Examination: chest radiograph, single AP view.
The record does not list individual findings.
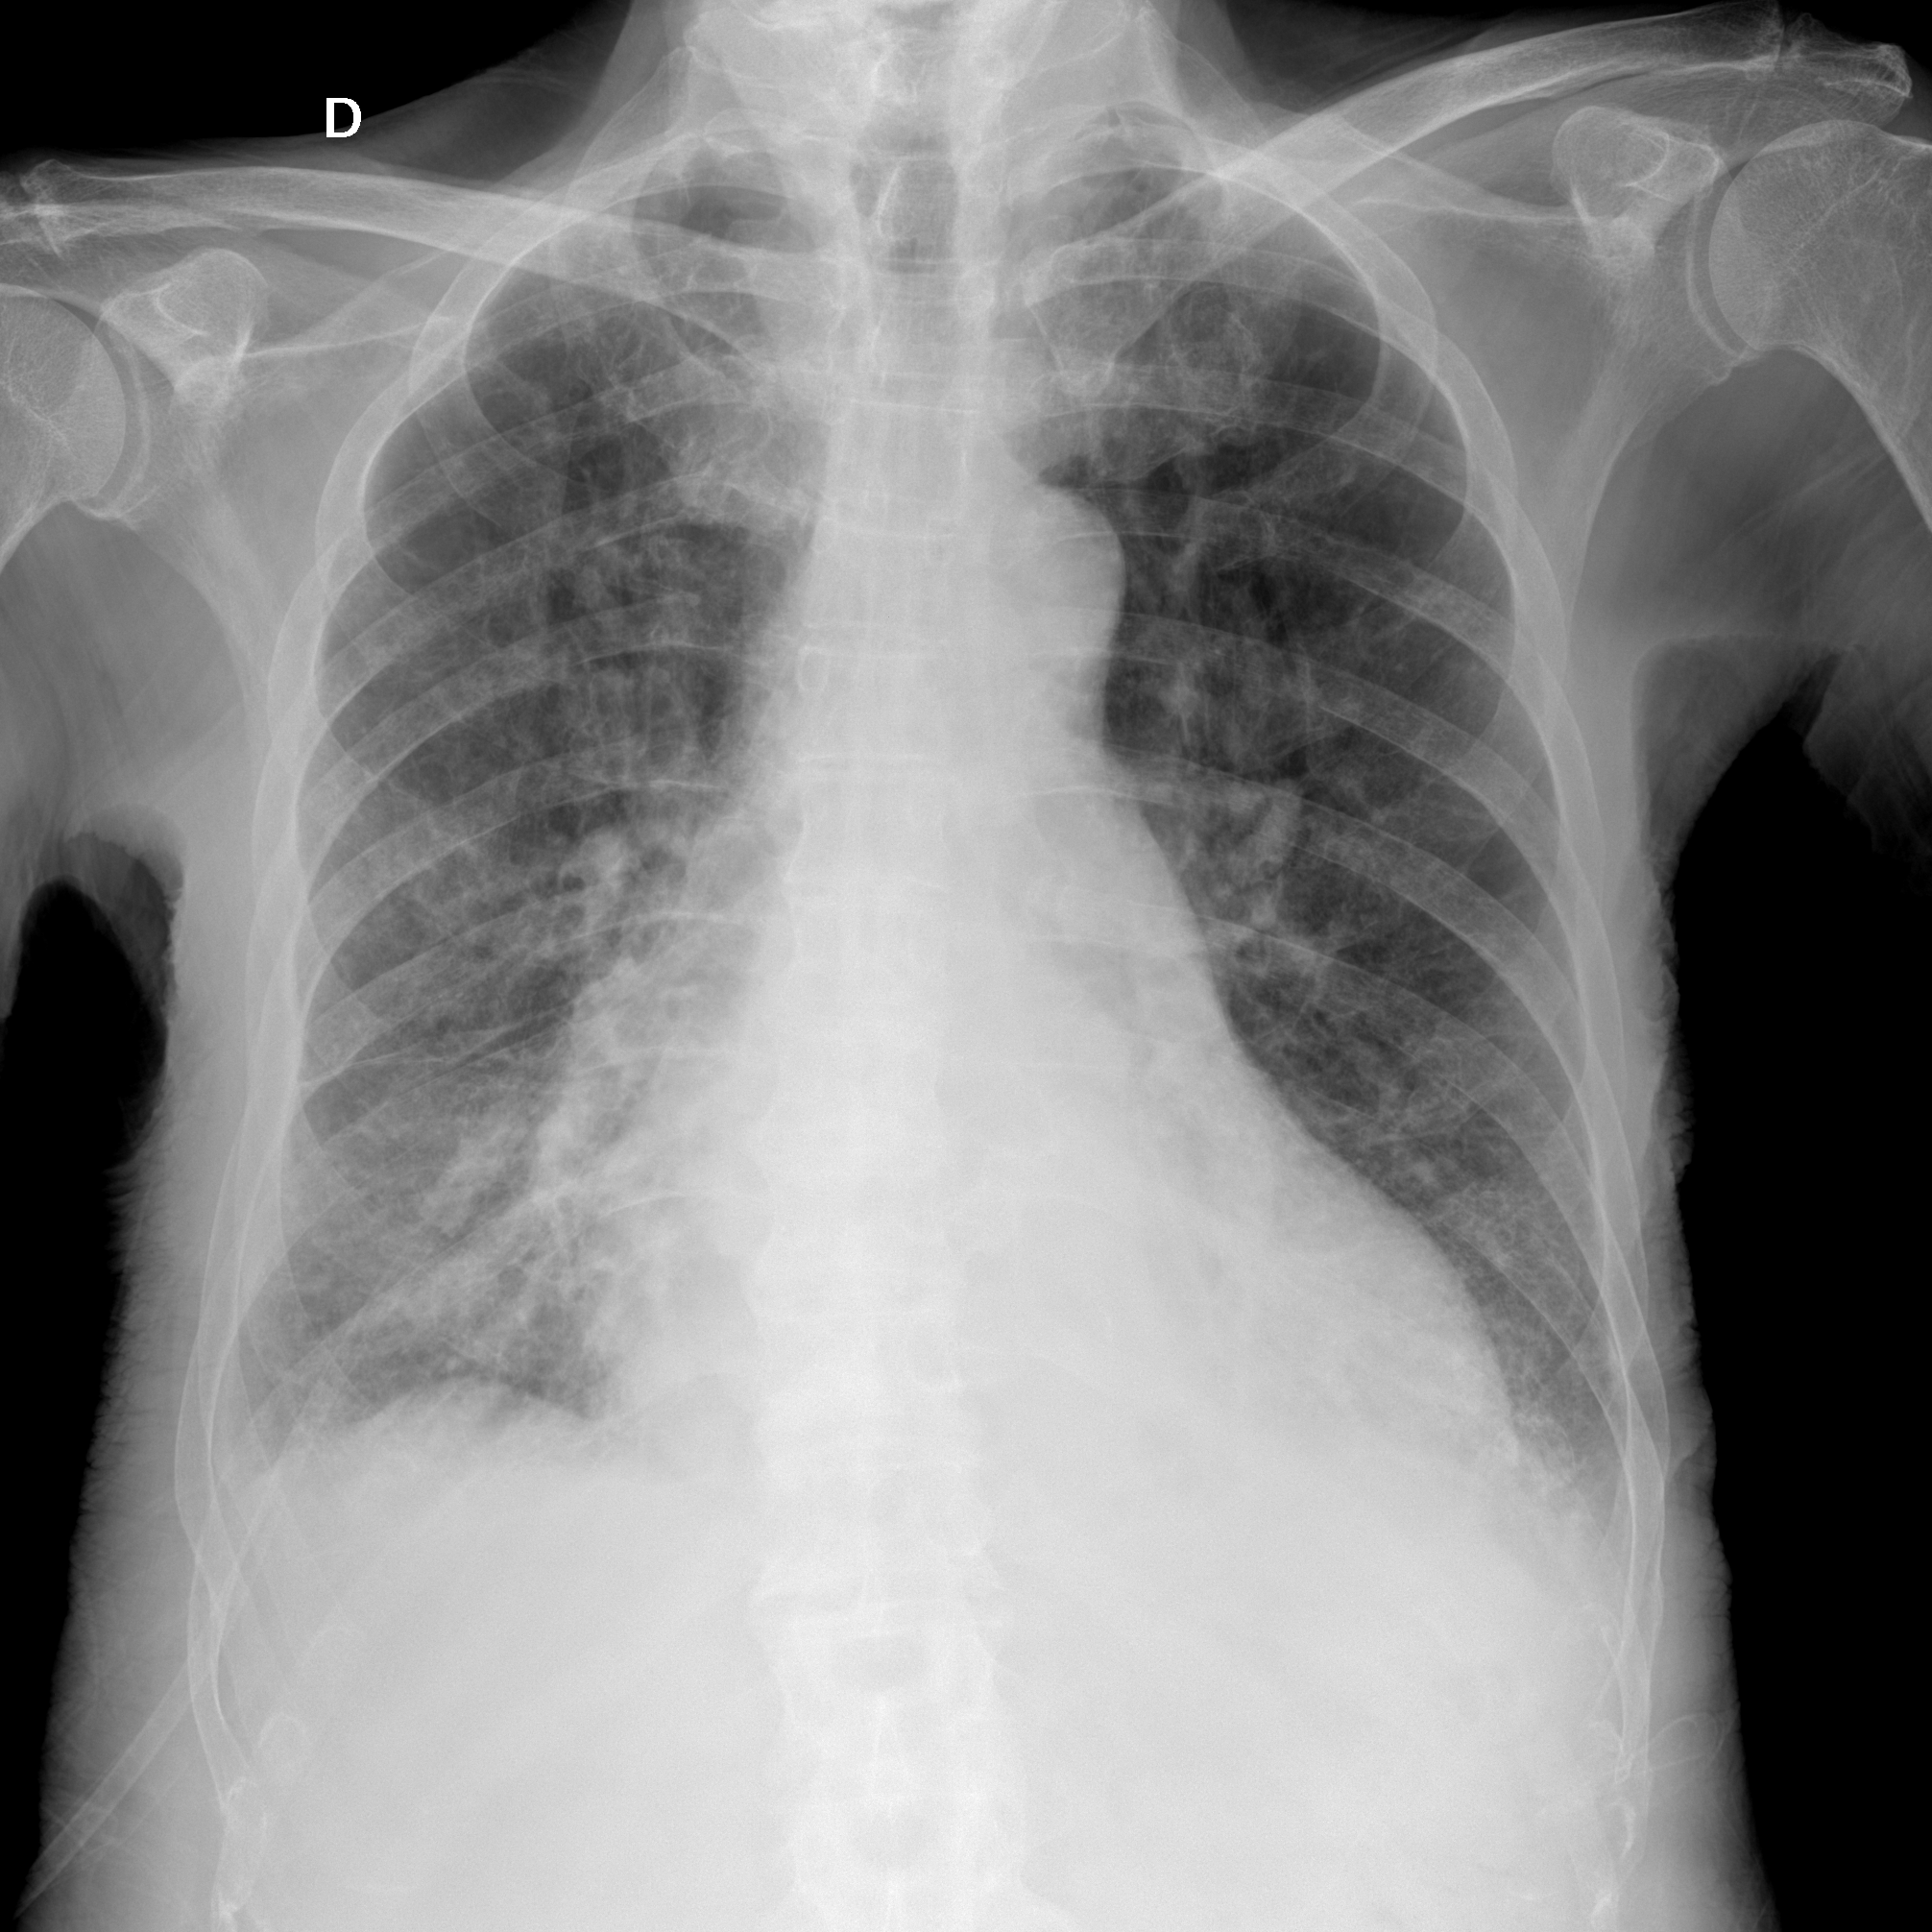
{"covid19_swab": "positive (virus detected)"}